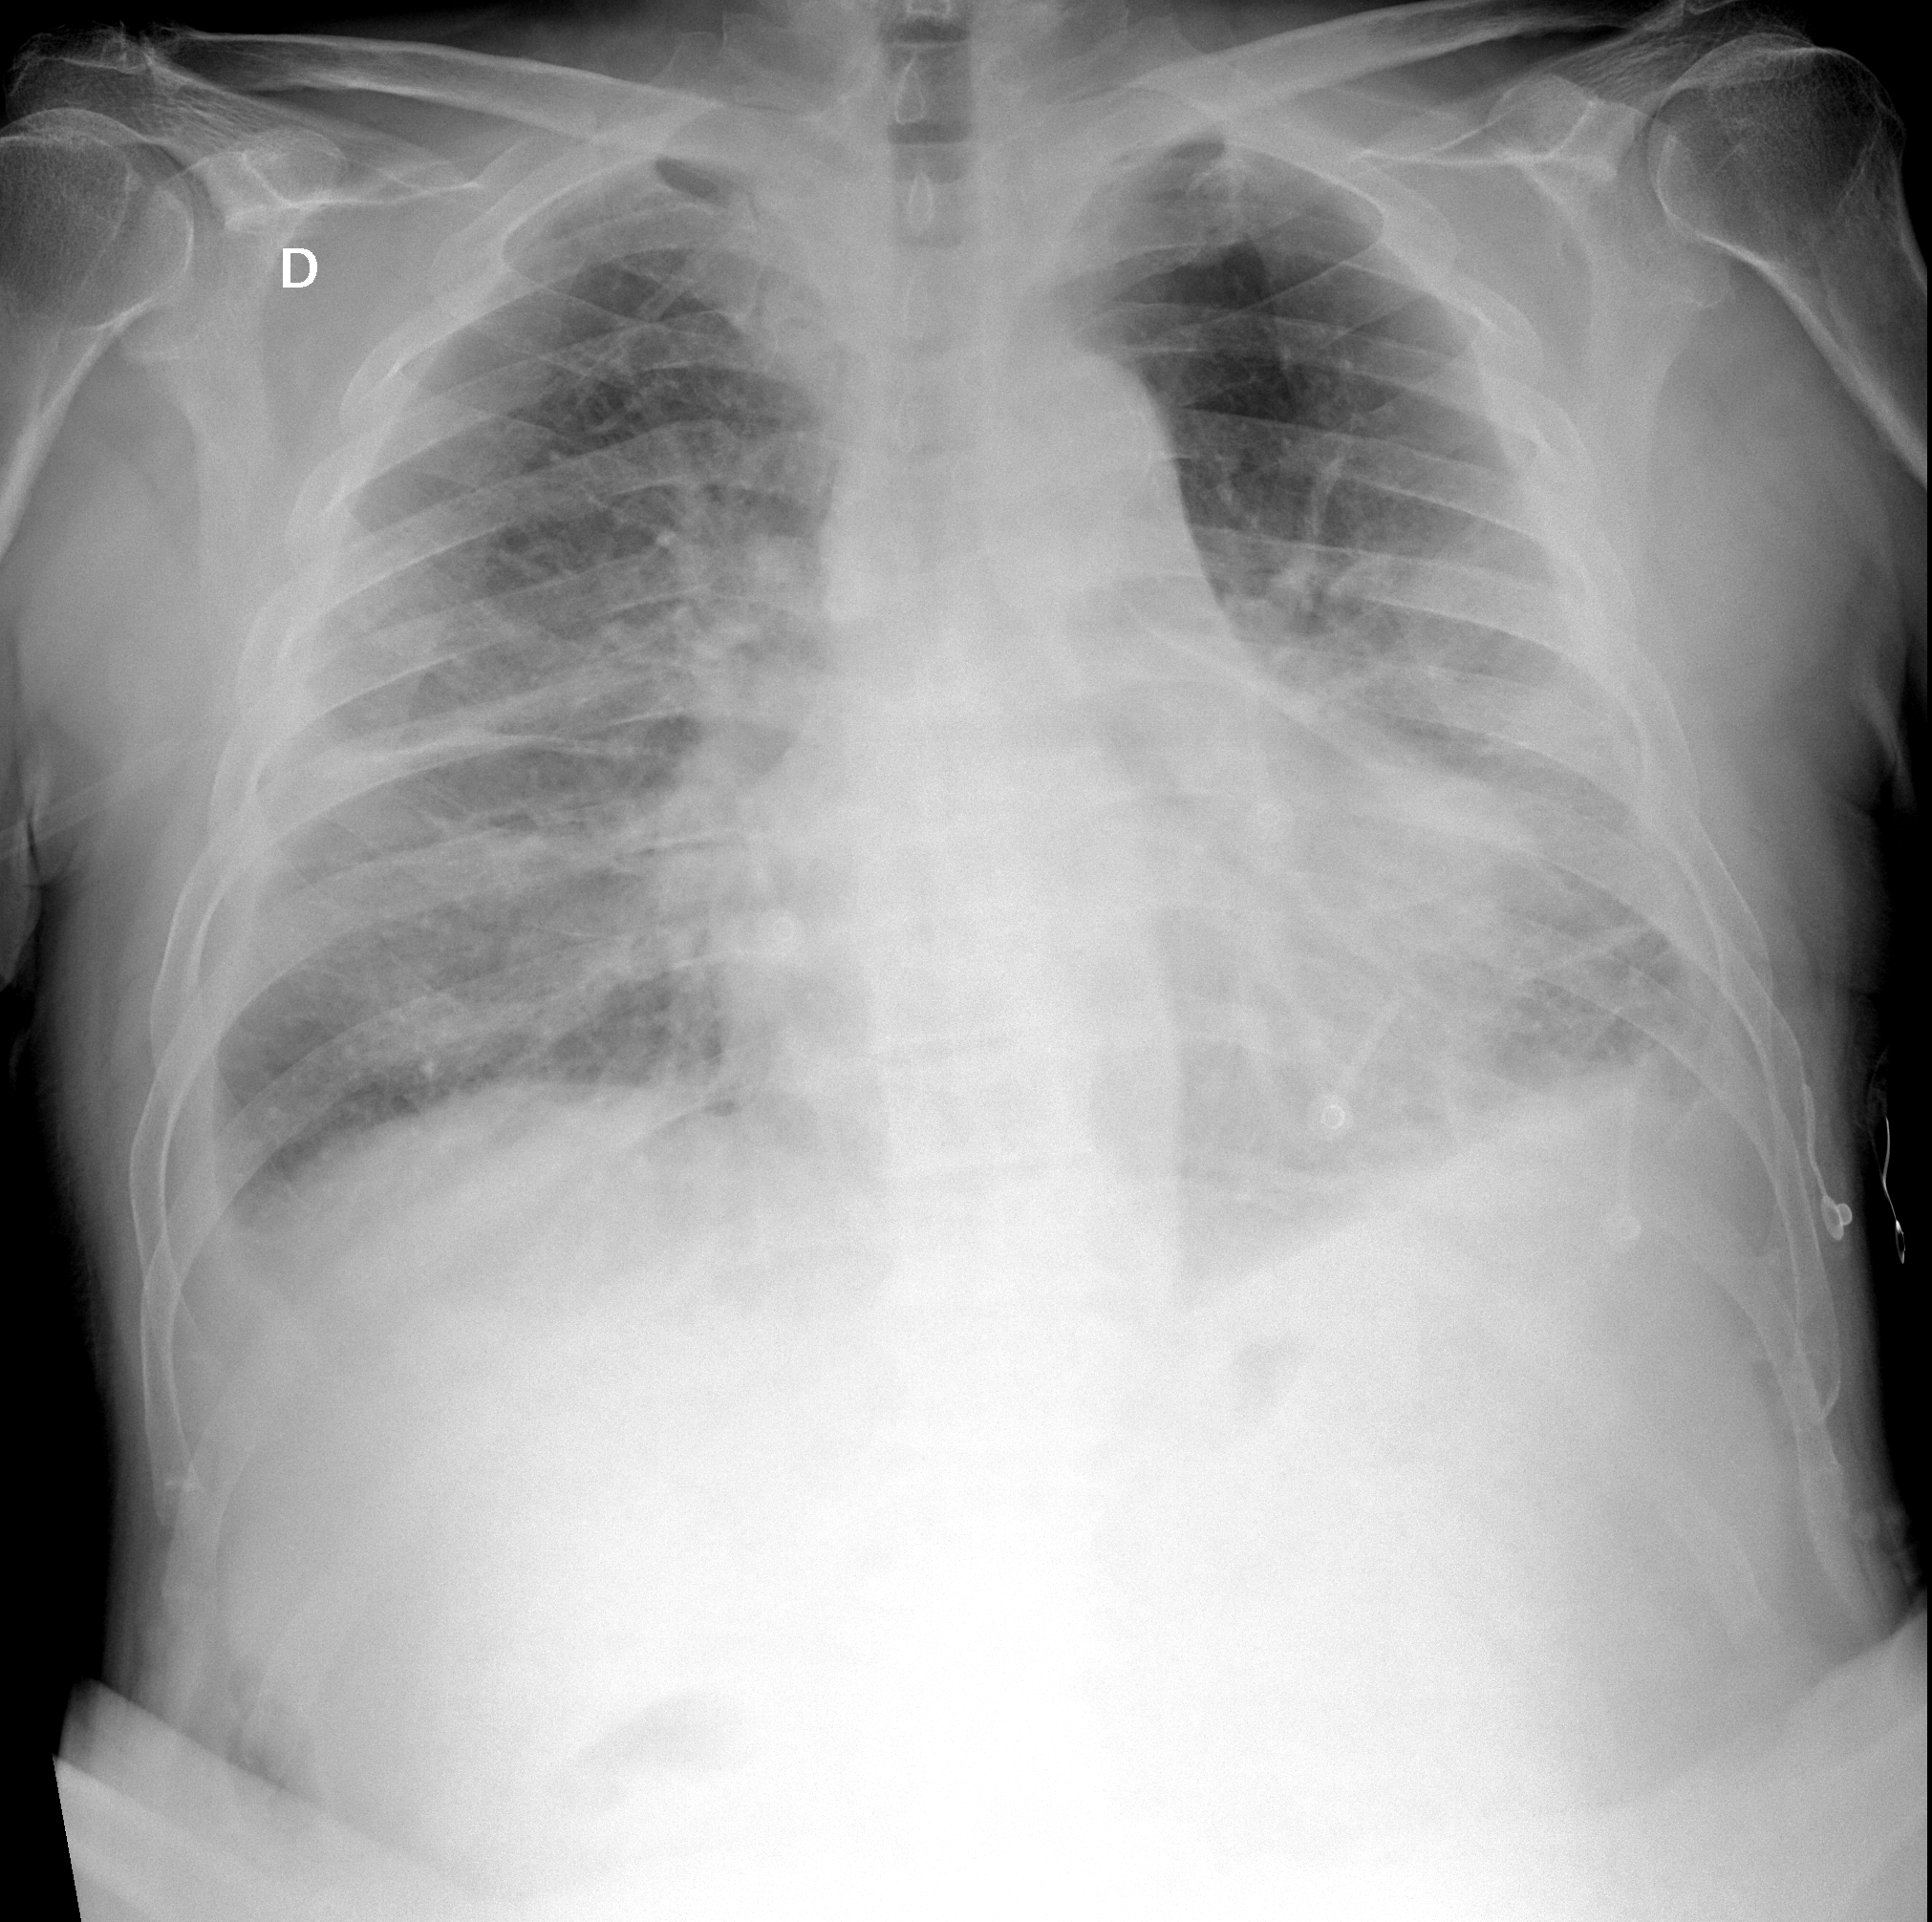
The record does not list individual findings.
Chest X-ray, AP projection.
A nasopharyngeal swab did not detect SARS-CoV-2 in this patient.
The examination was labelled abnormal.